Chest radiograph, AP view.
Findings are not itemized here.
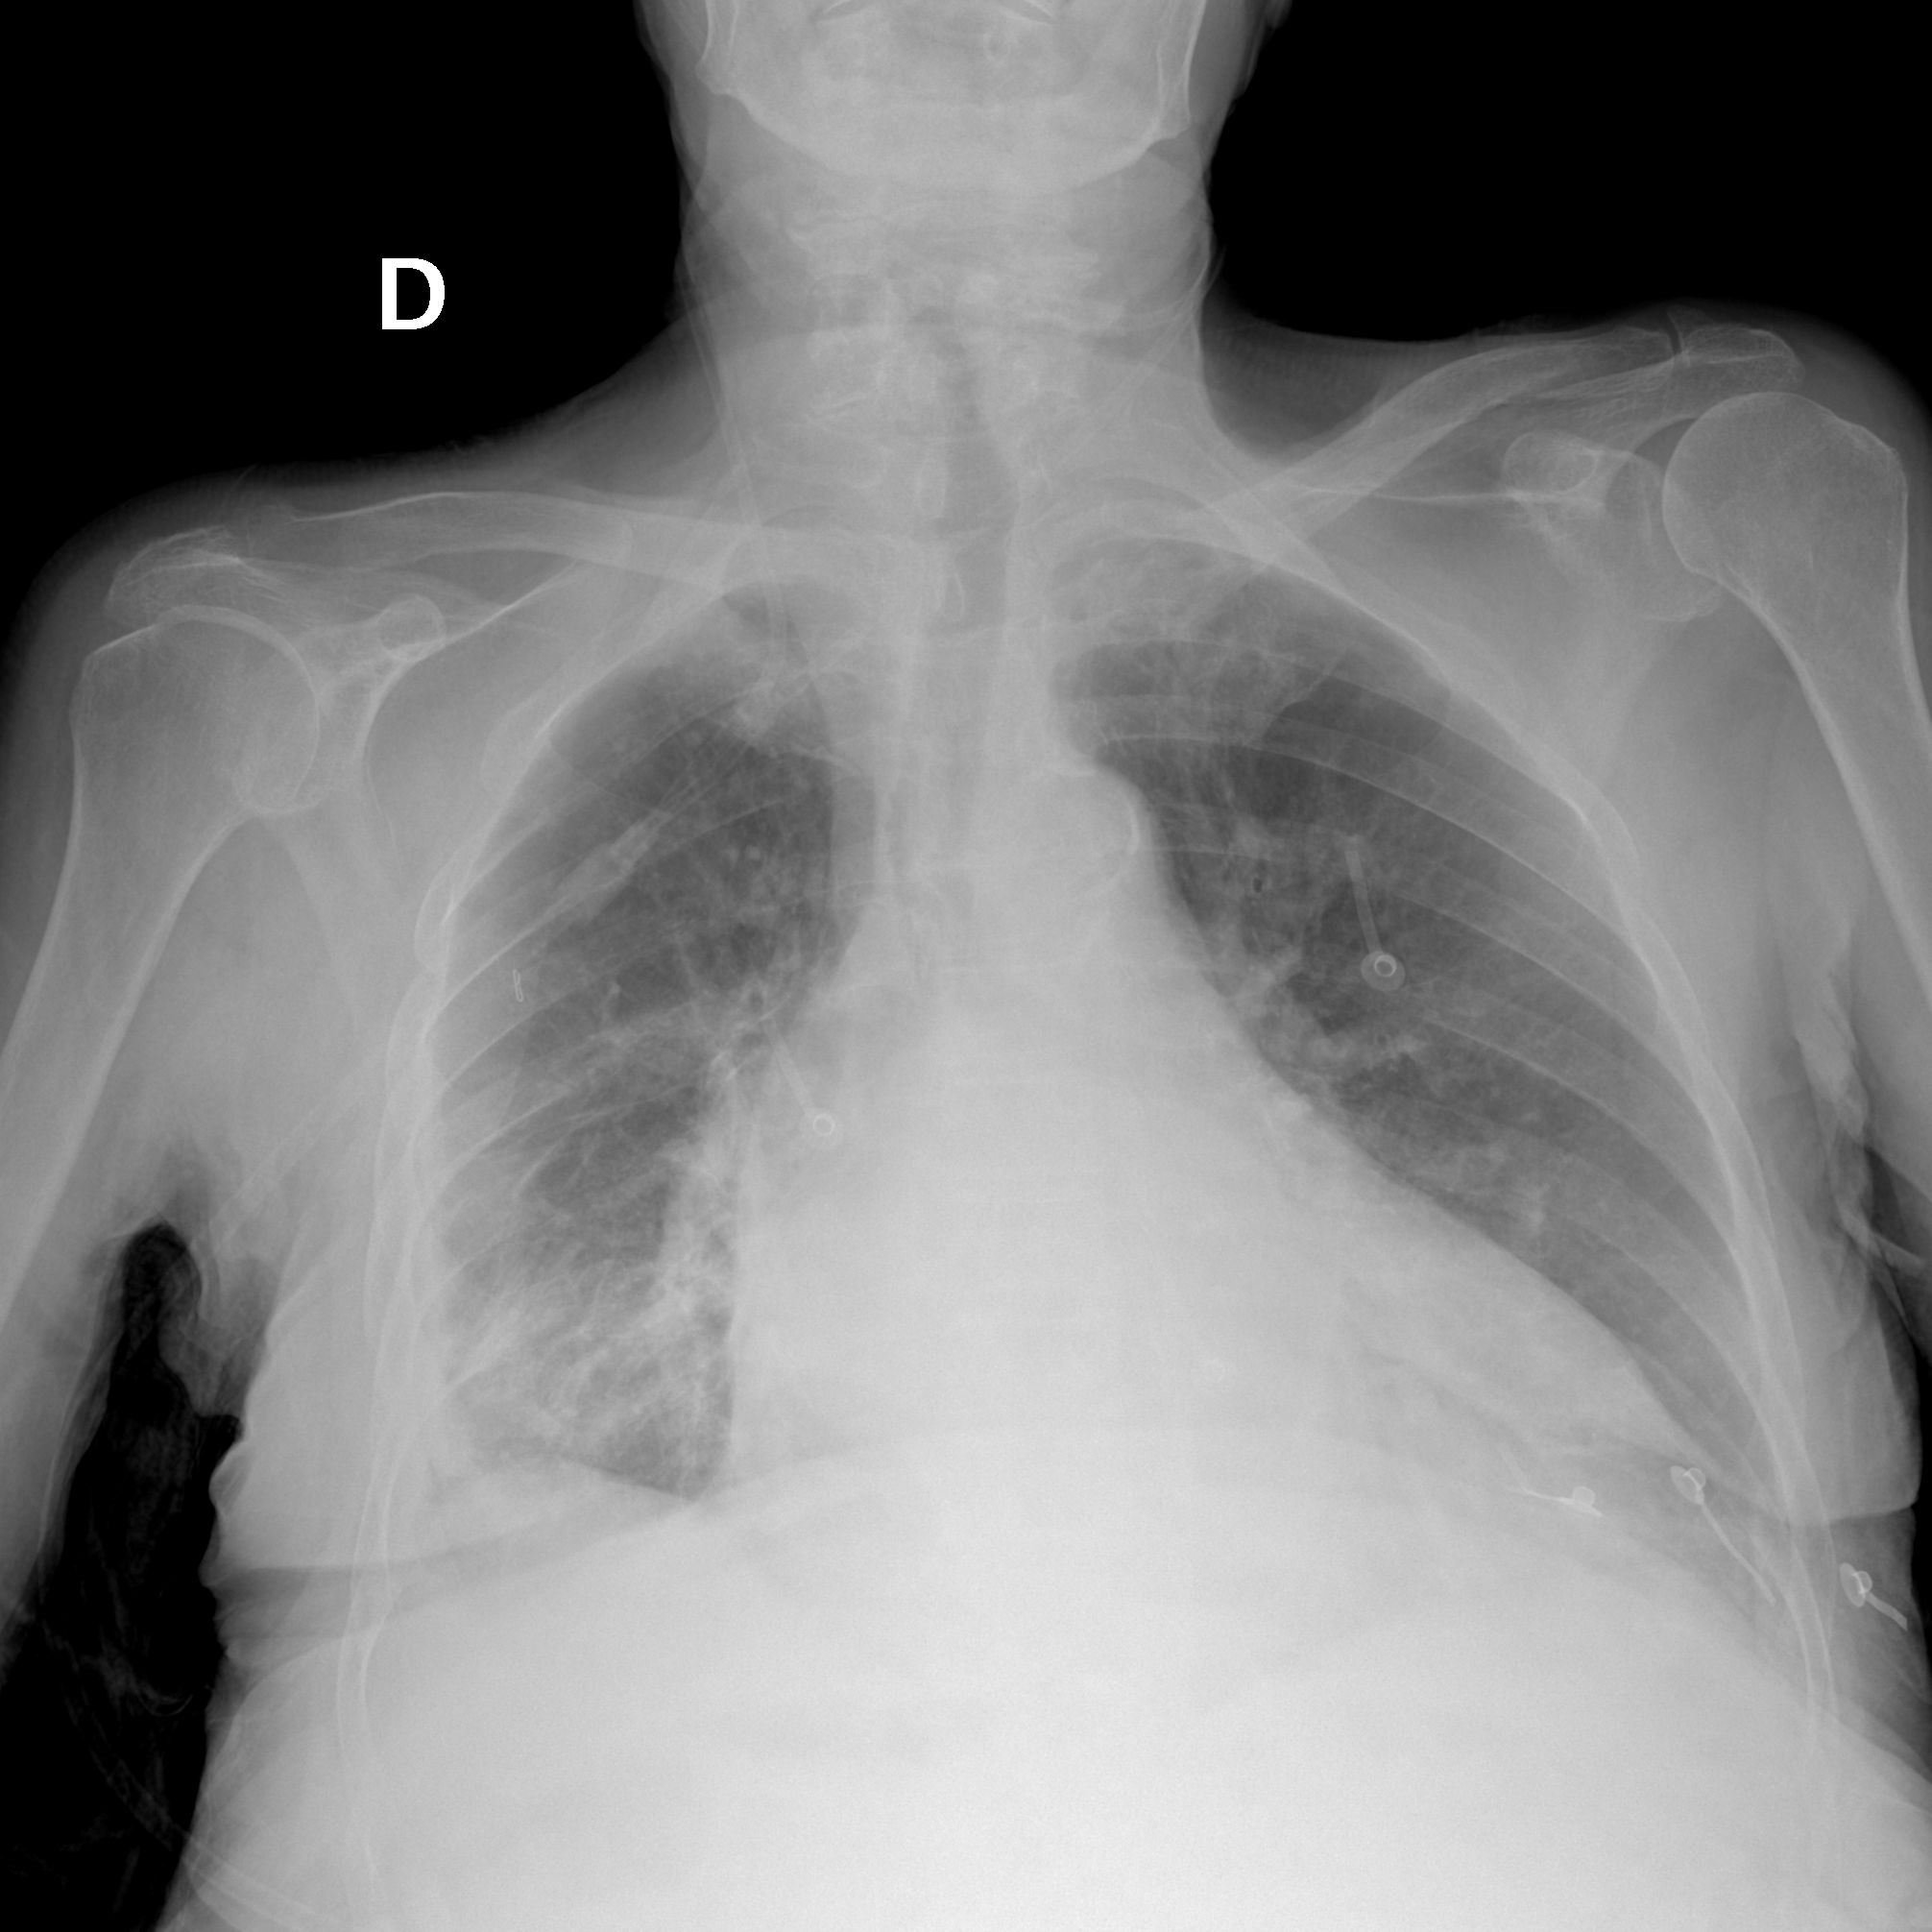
Laboratory testing of a nasopharyngeal swab was positive for SARS-CoV-2.